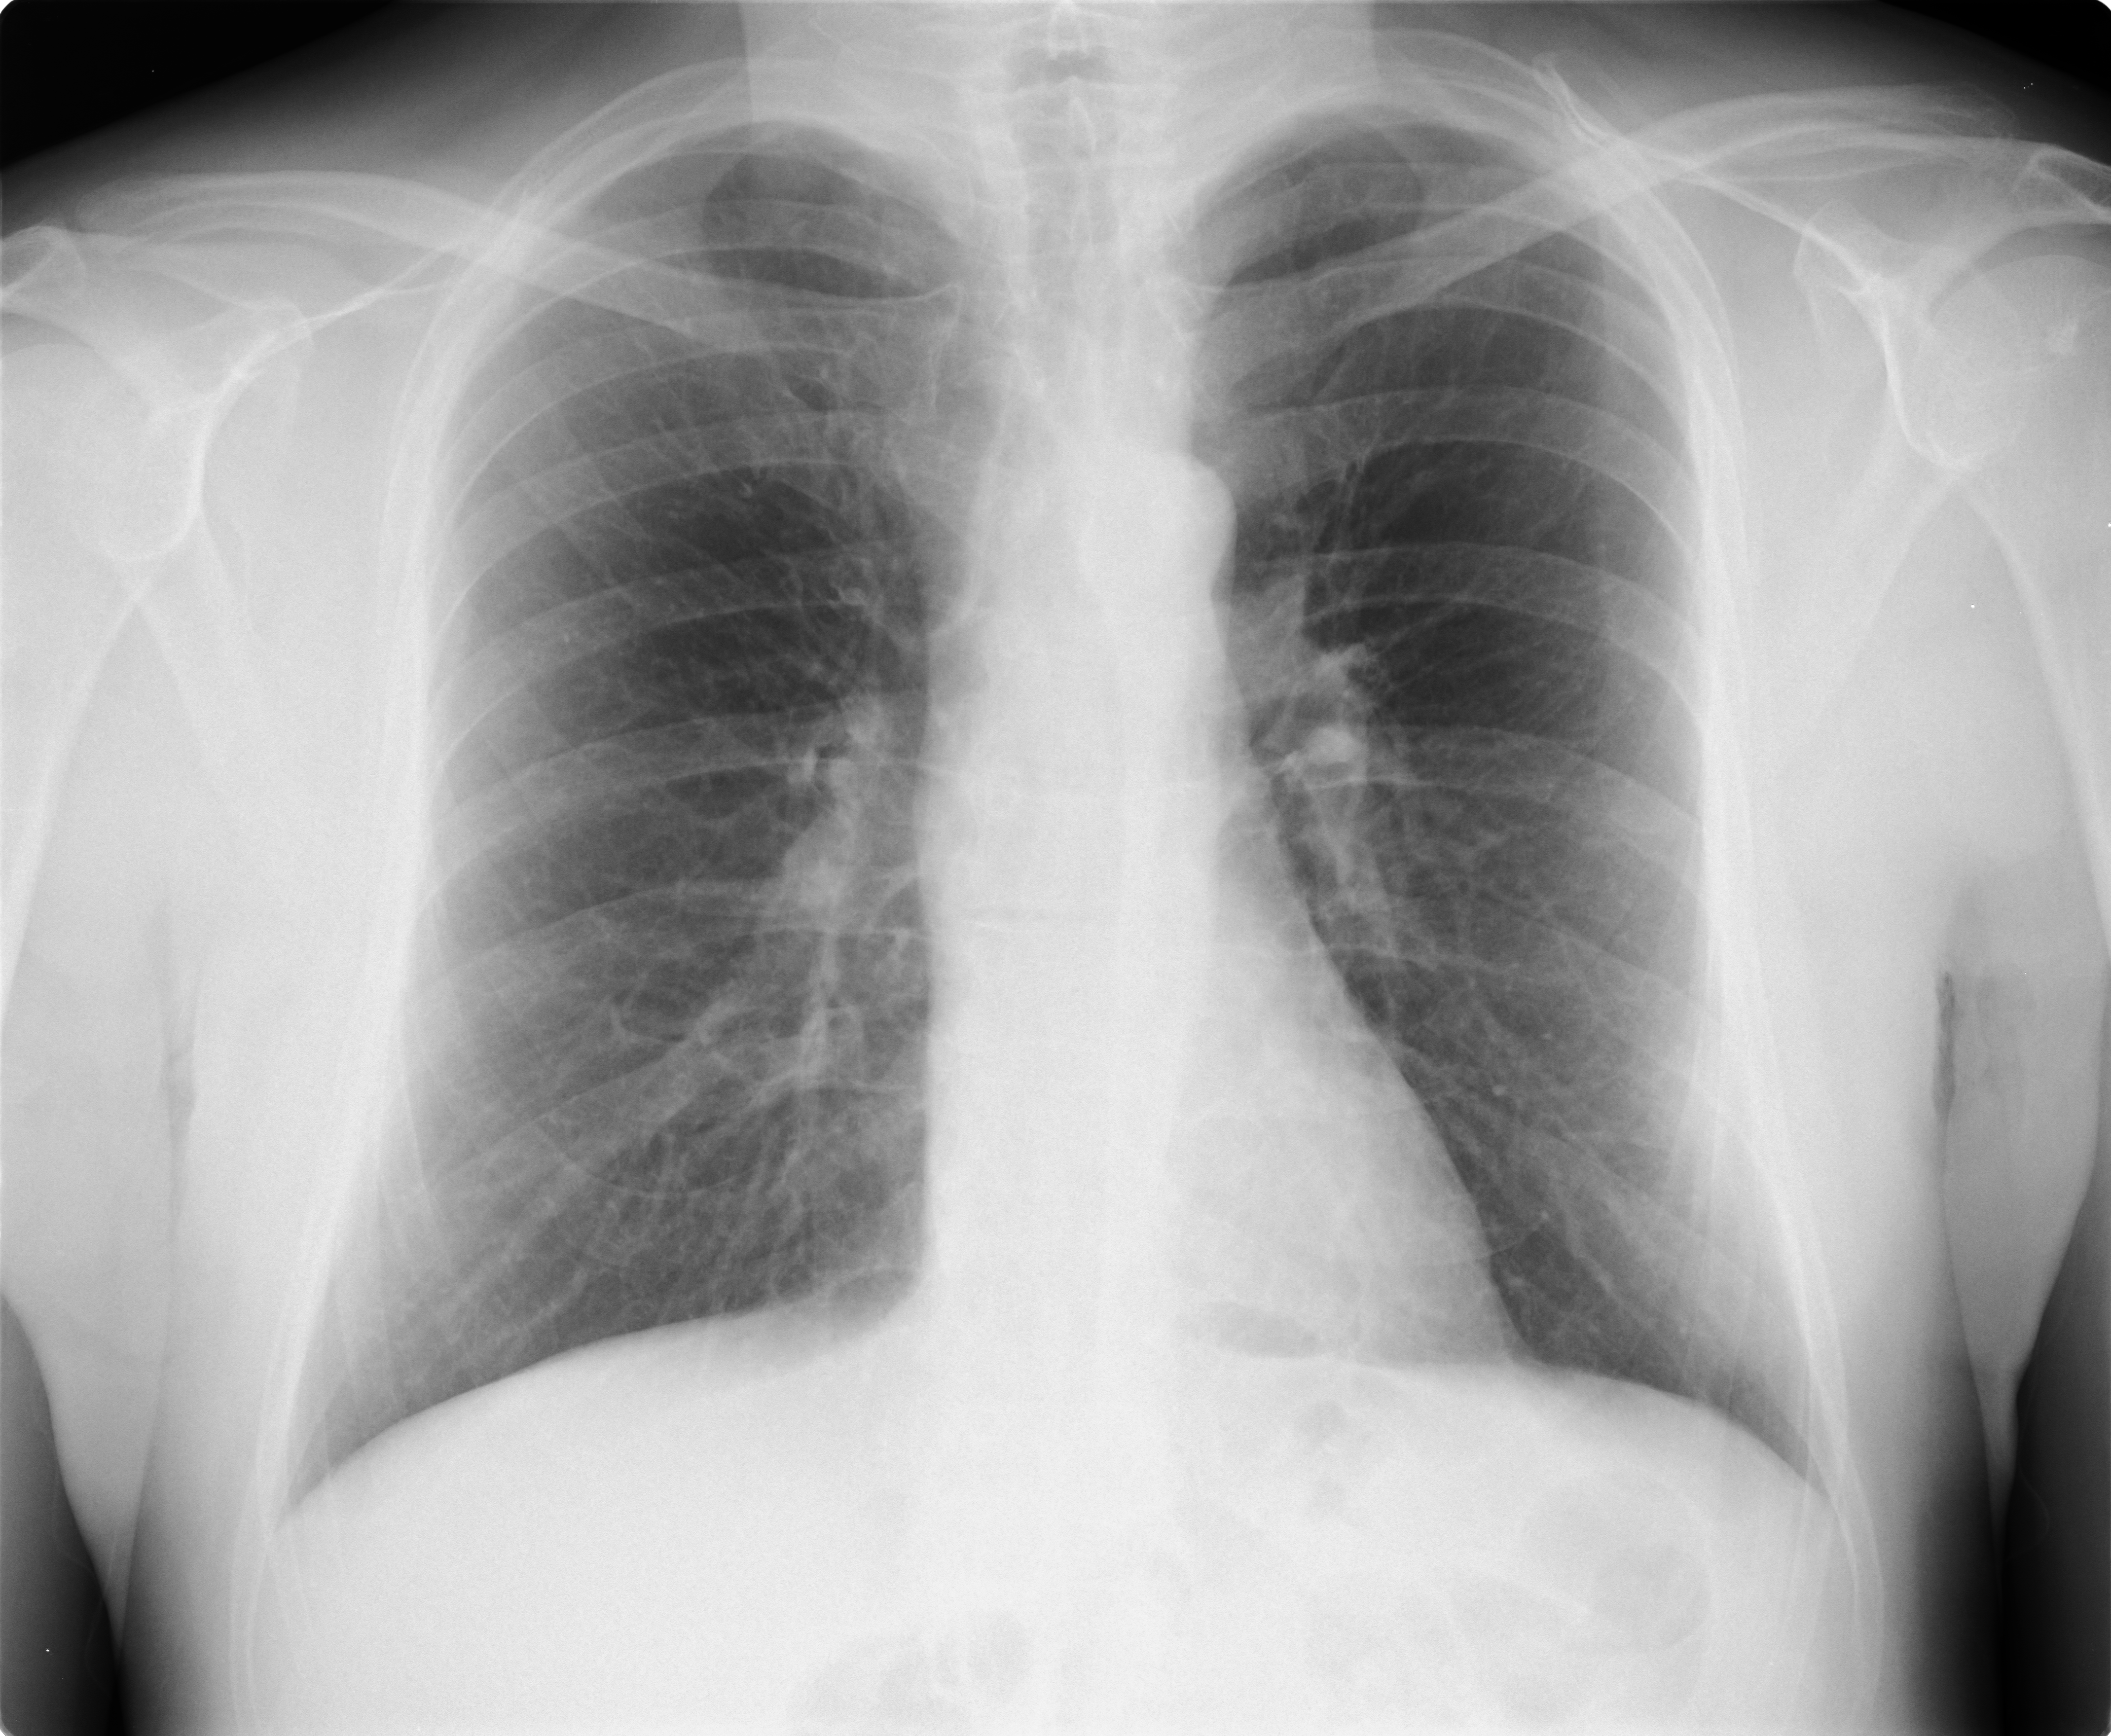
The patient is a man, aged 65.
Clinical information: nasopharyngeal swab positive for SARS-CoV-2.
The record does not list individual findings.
Plain film of the chest.
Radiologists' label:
No apparent lung pathology.